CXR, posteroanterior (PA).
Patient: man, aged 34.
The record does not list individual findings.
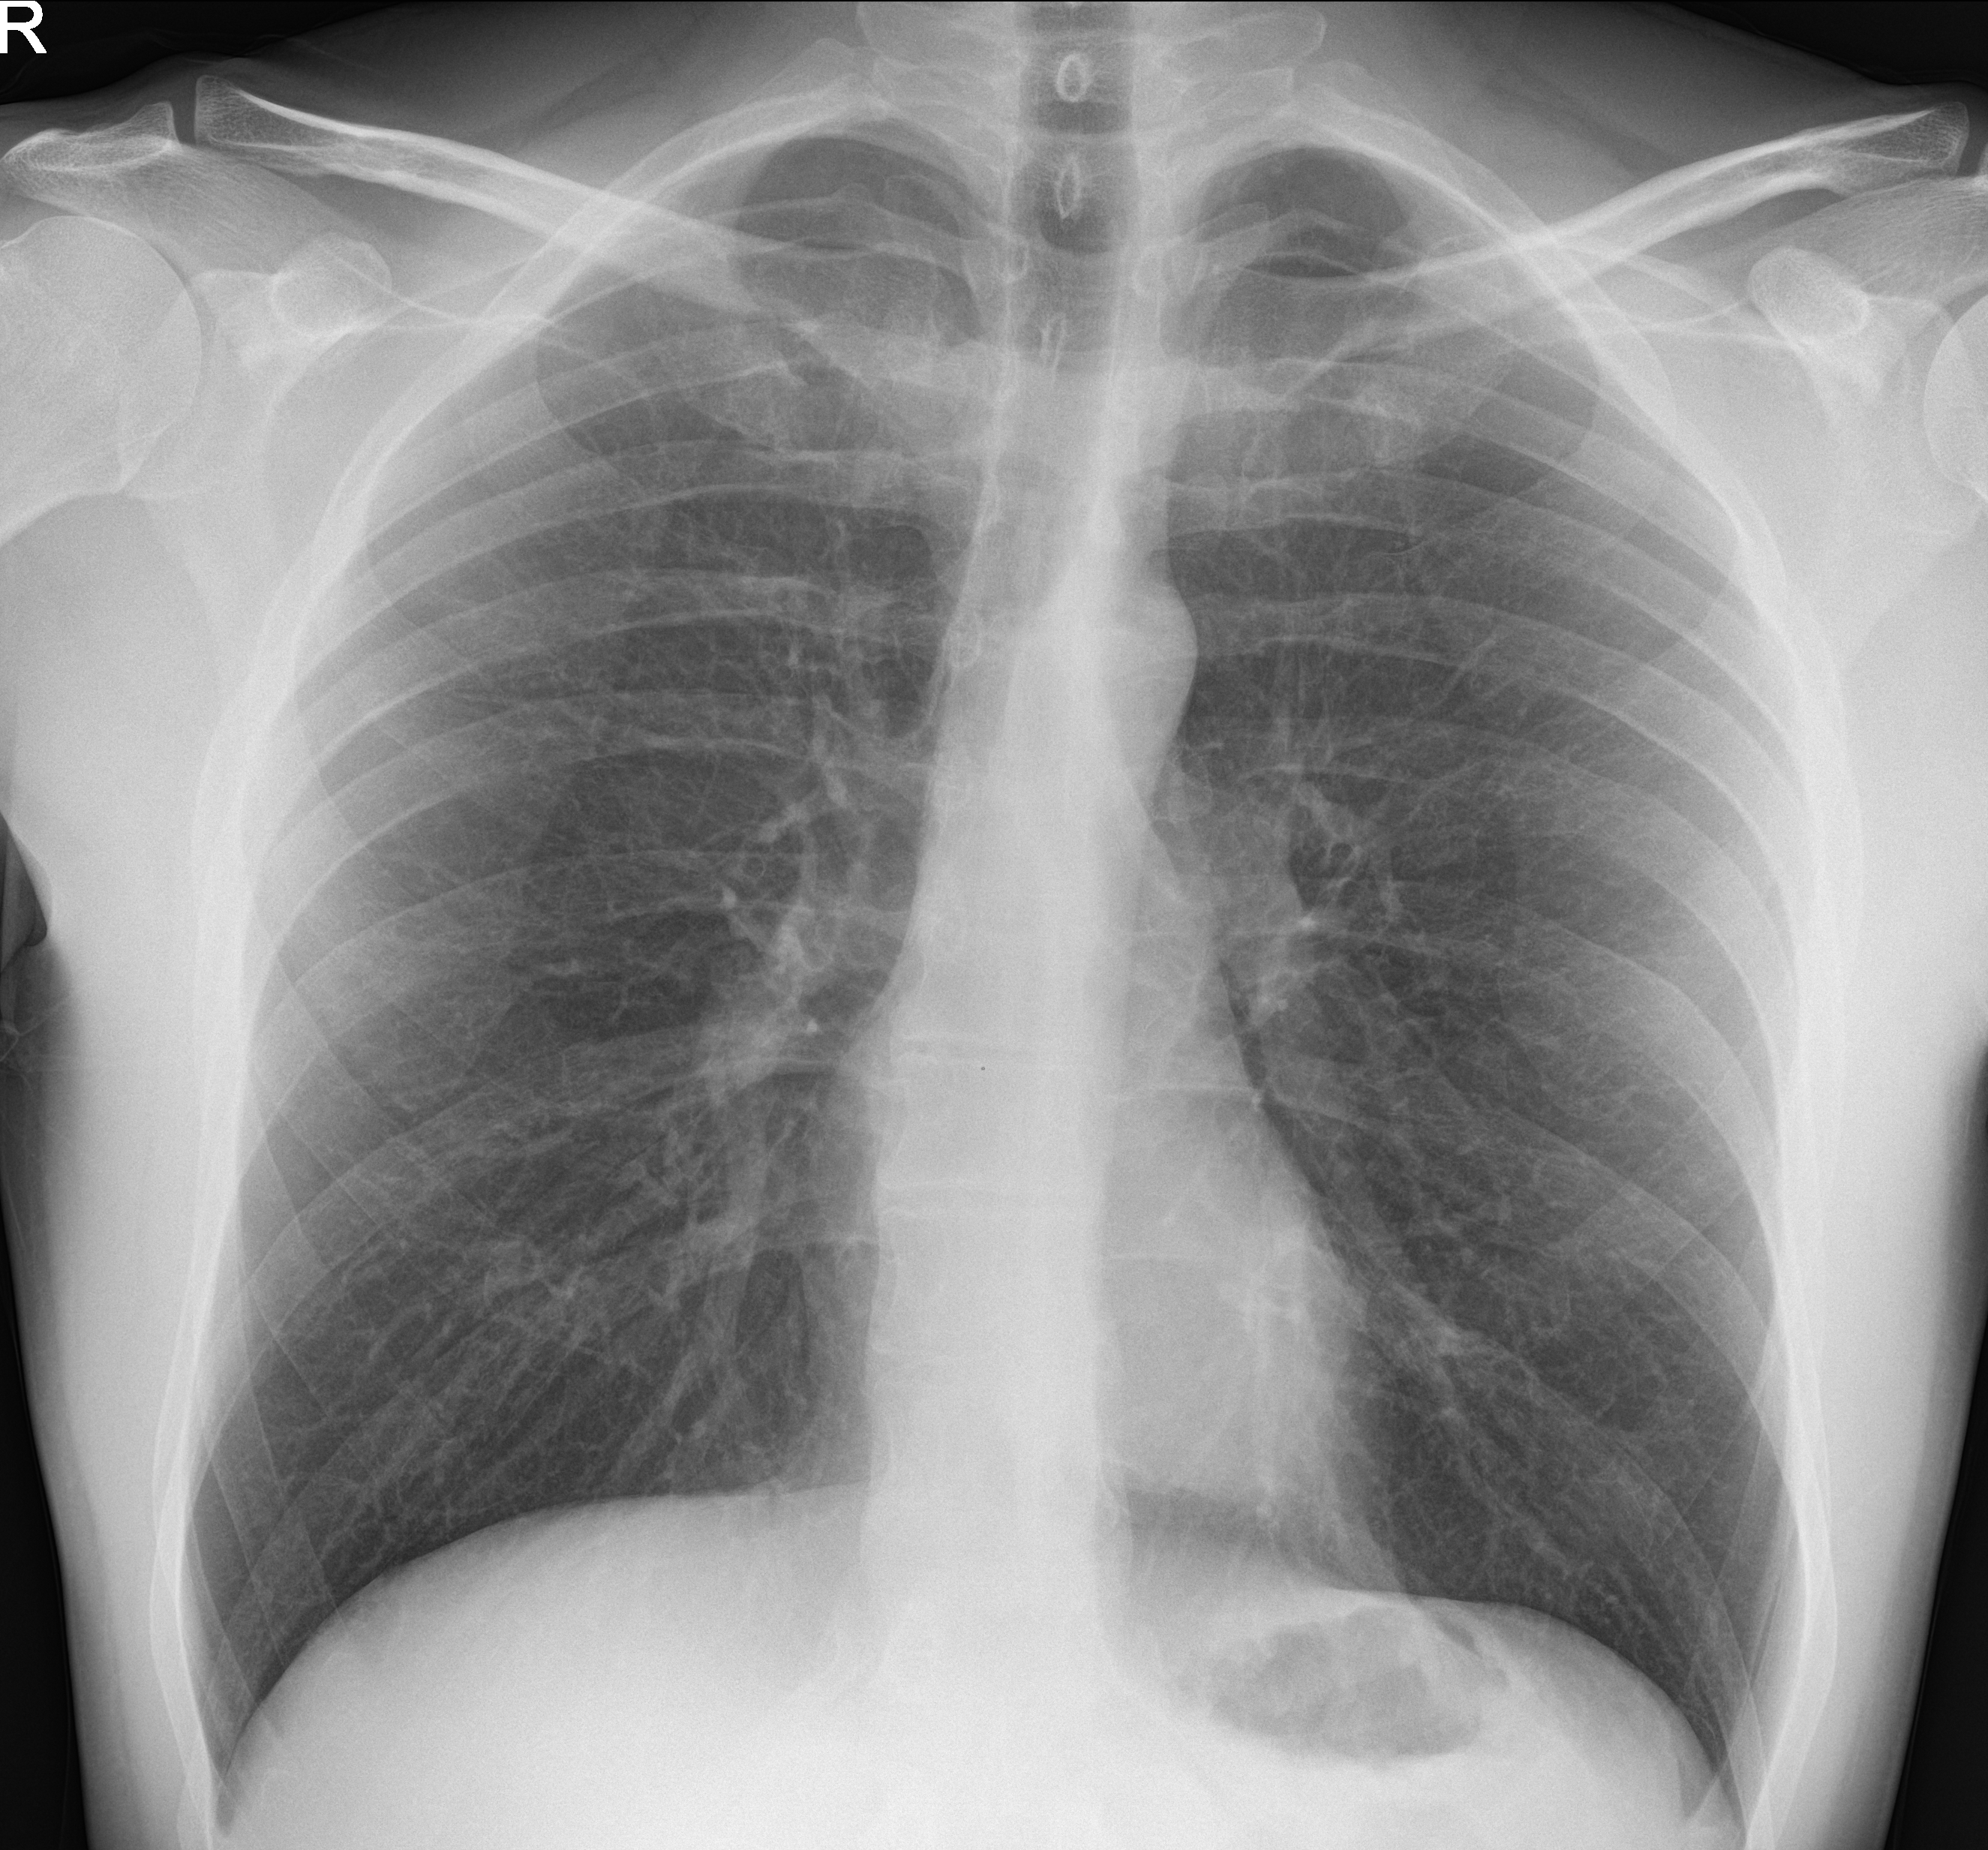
The patient tested negative for COVID-19 on a nasopharyngeal swab.